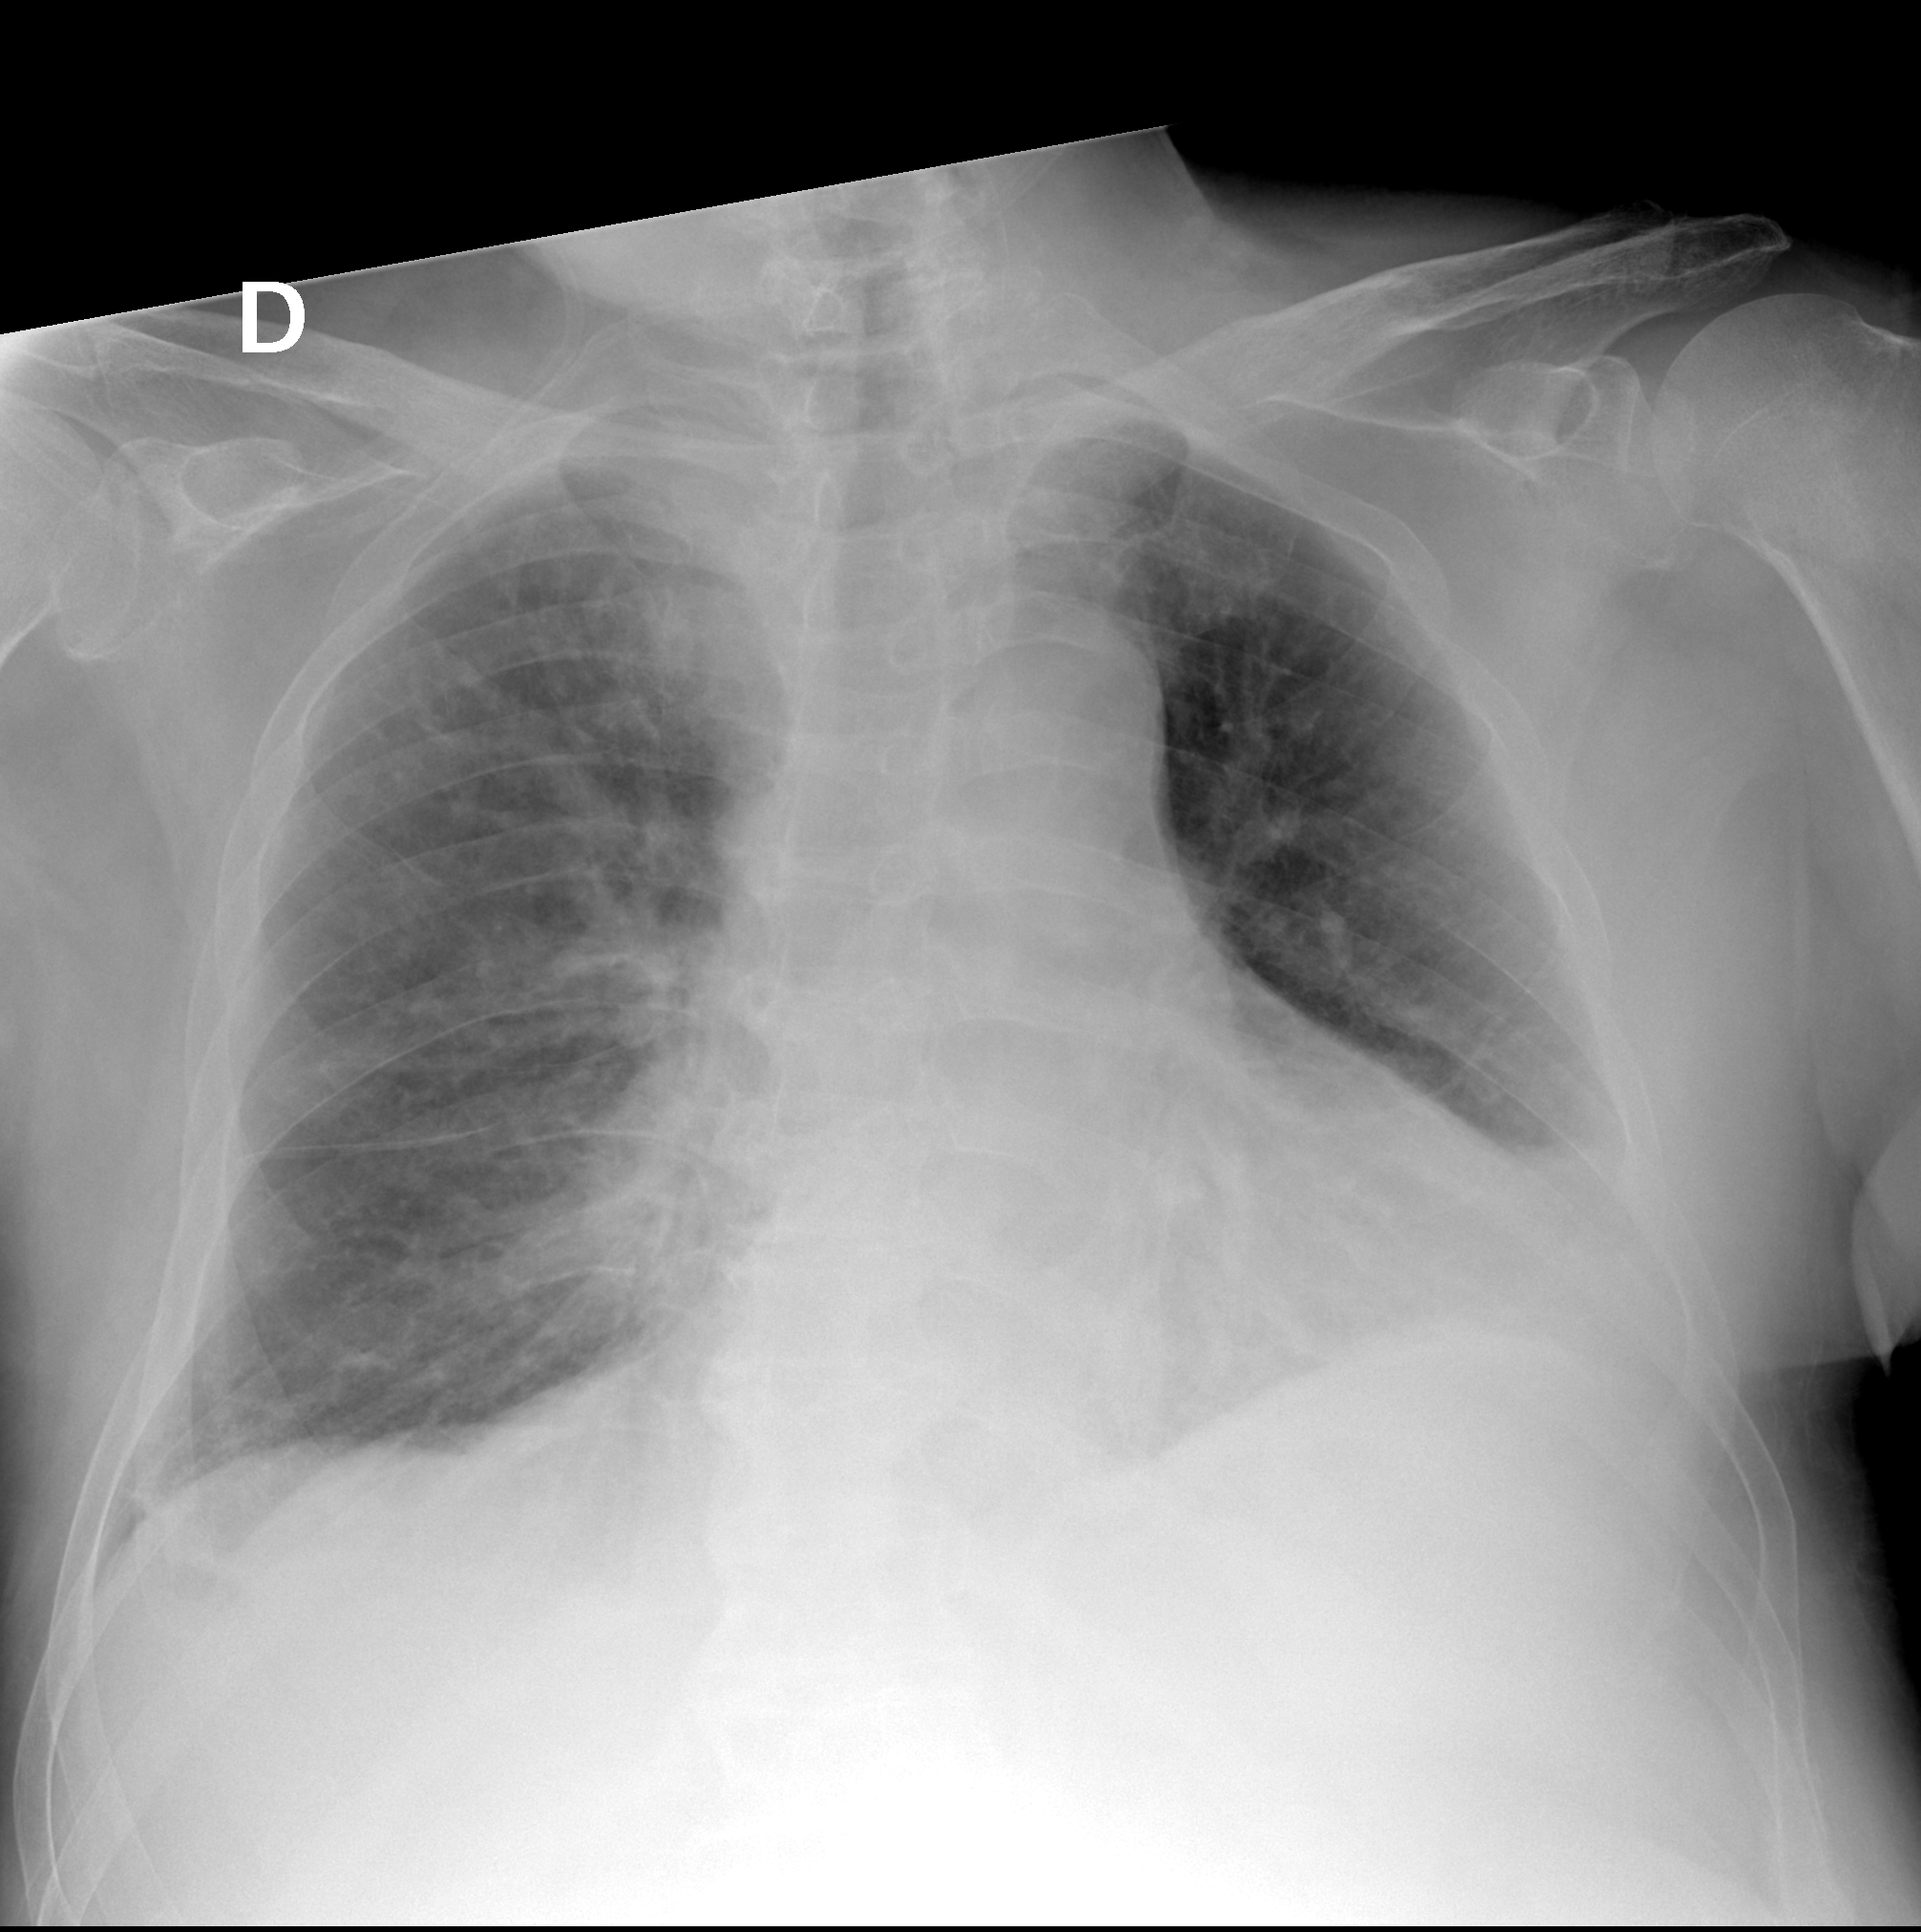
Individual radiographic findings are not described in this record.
Examination: chest radiograph, single AP view.
SARS-CoV-2 swab:
Positive.